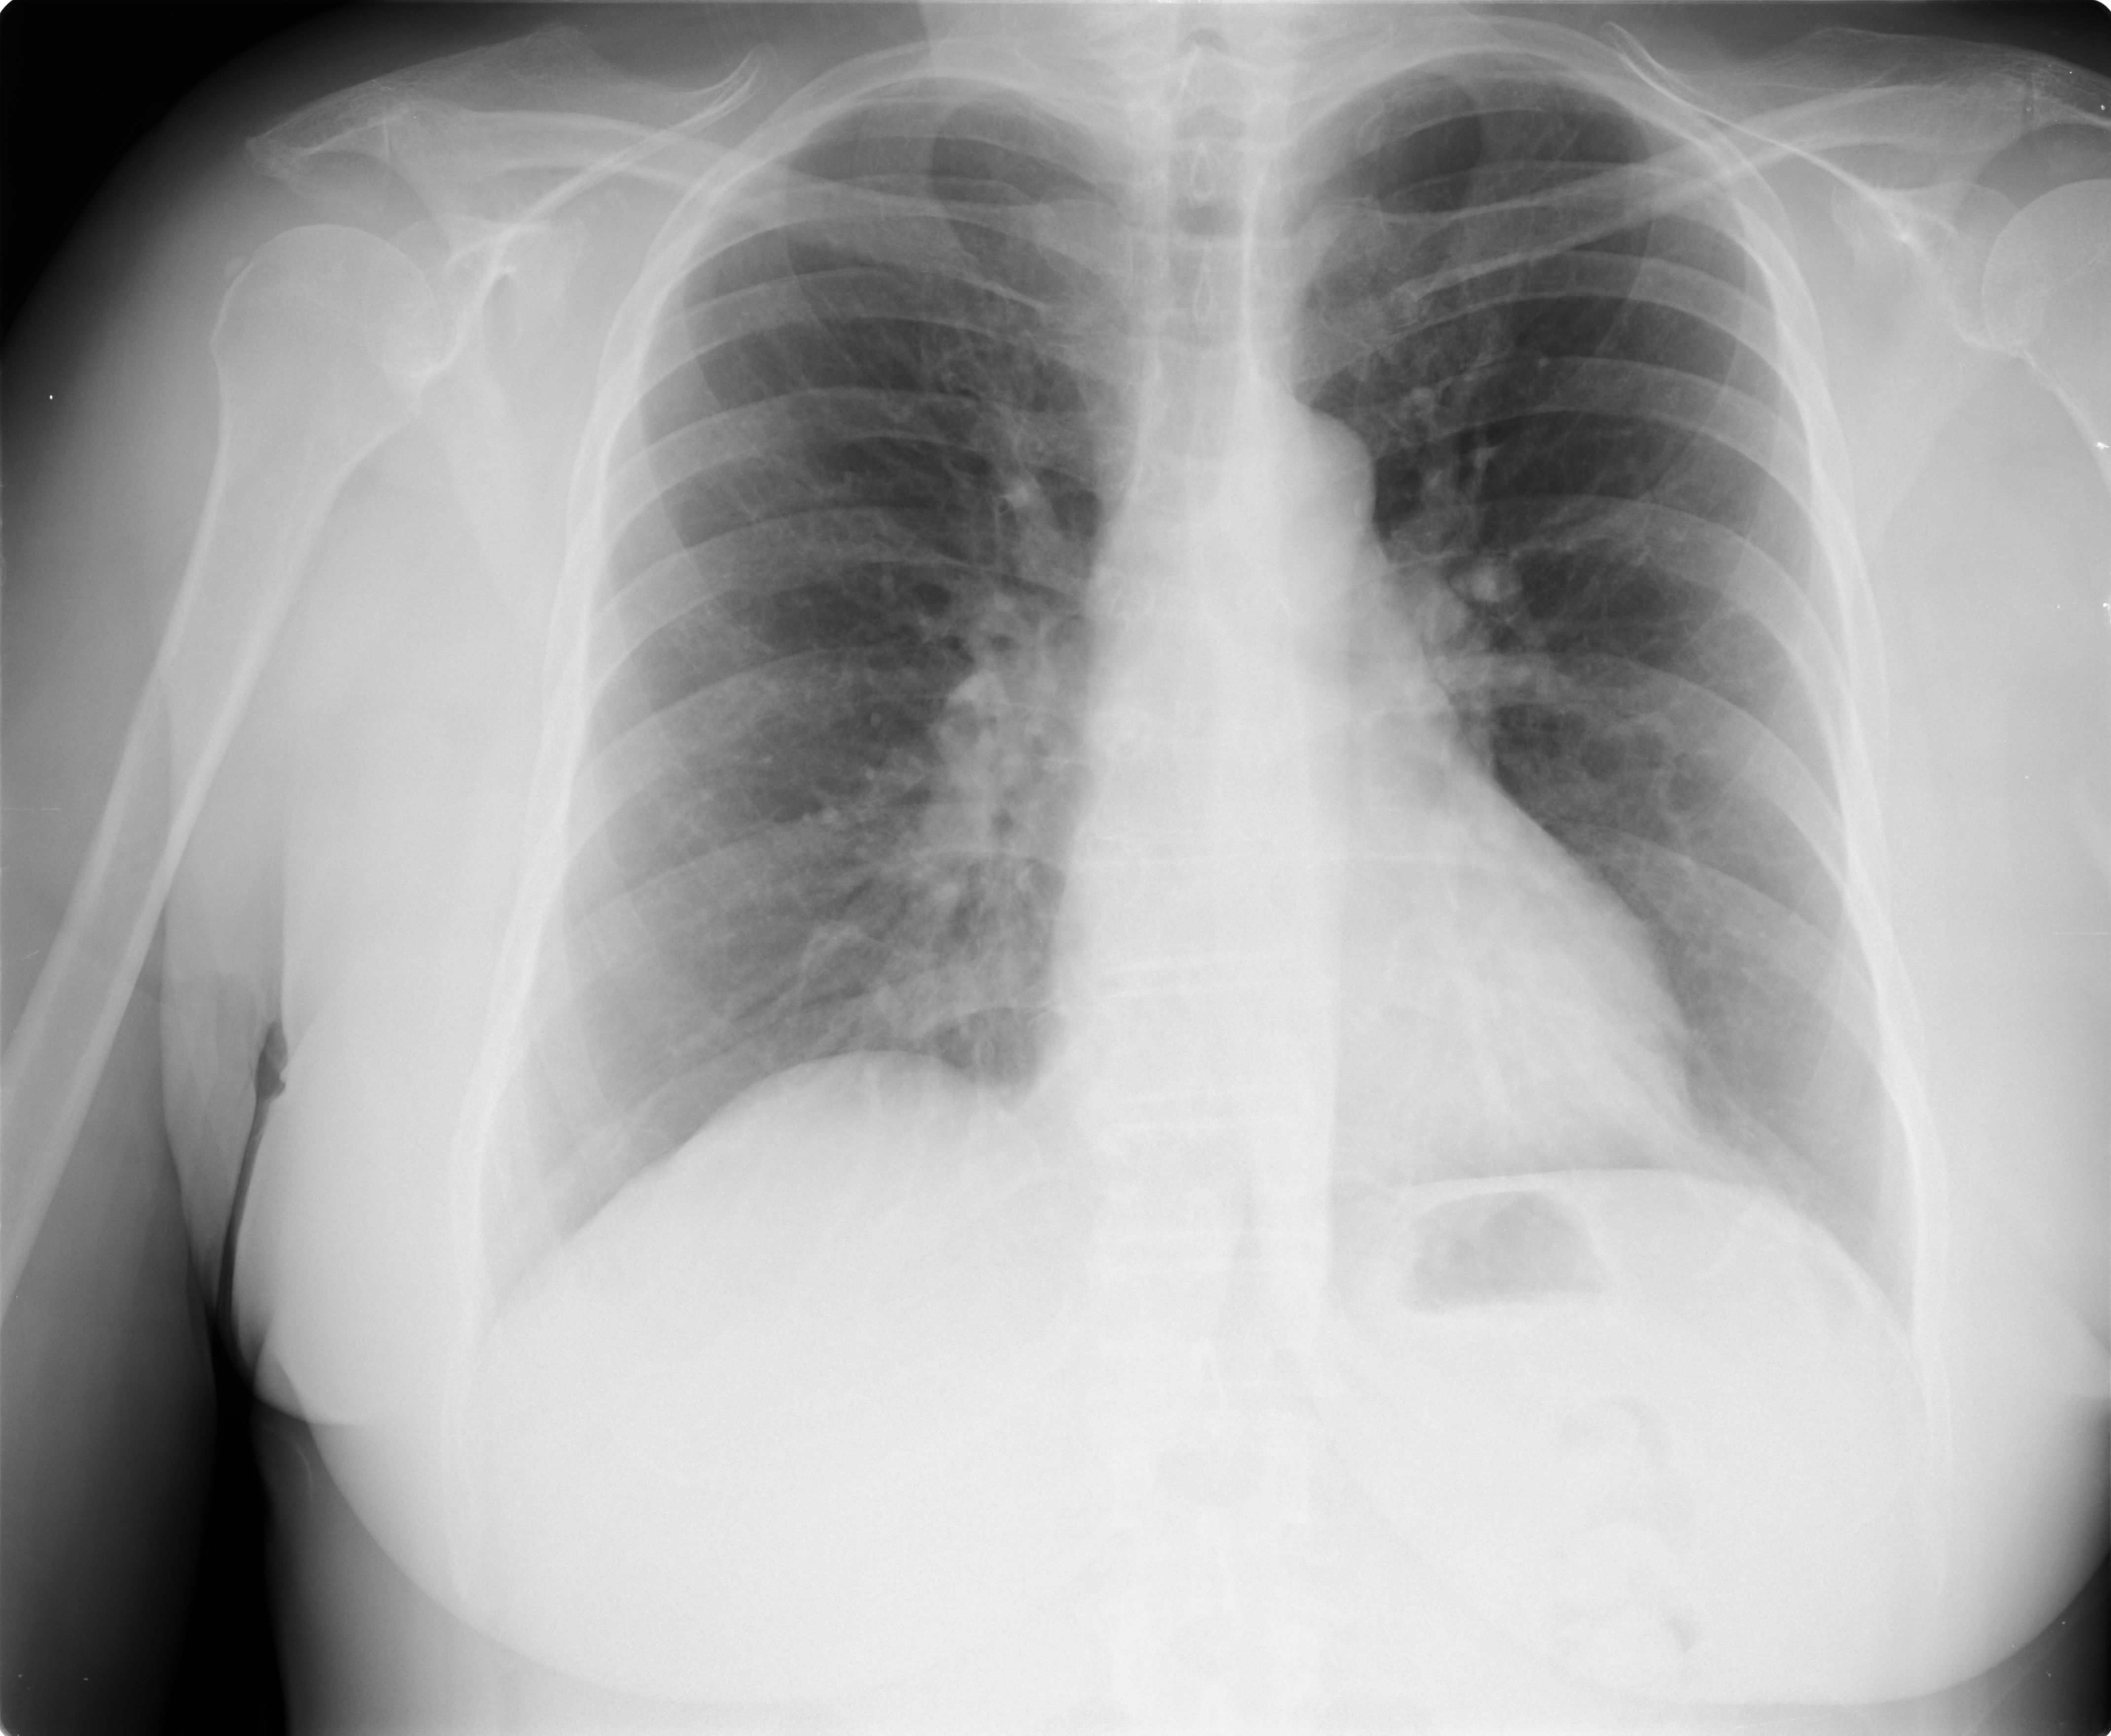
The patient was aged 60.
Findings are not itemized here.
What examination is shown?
Plain film of the chest.
The nasopharyngeal swab was negative for SARS-CoV-2.
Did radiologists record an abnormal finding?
No. The radiologists saw no apparent lung abnormality.